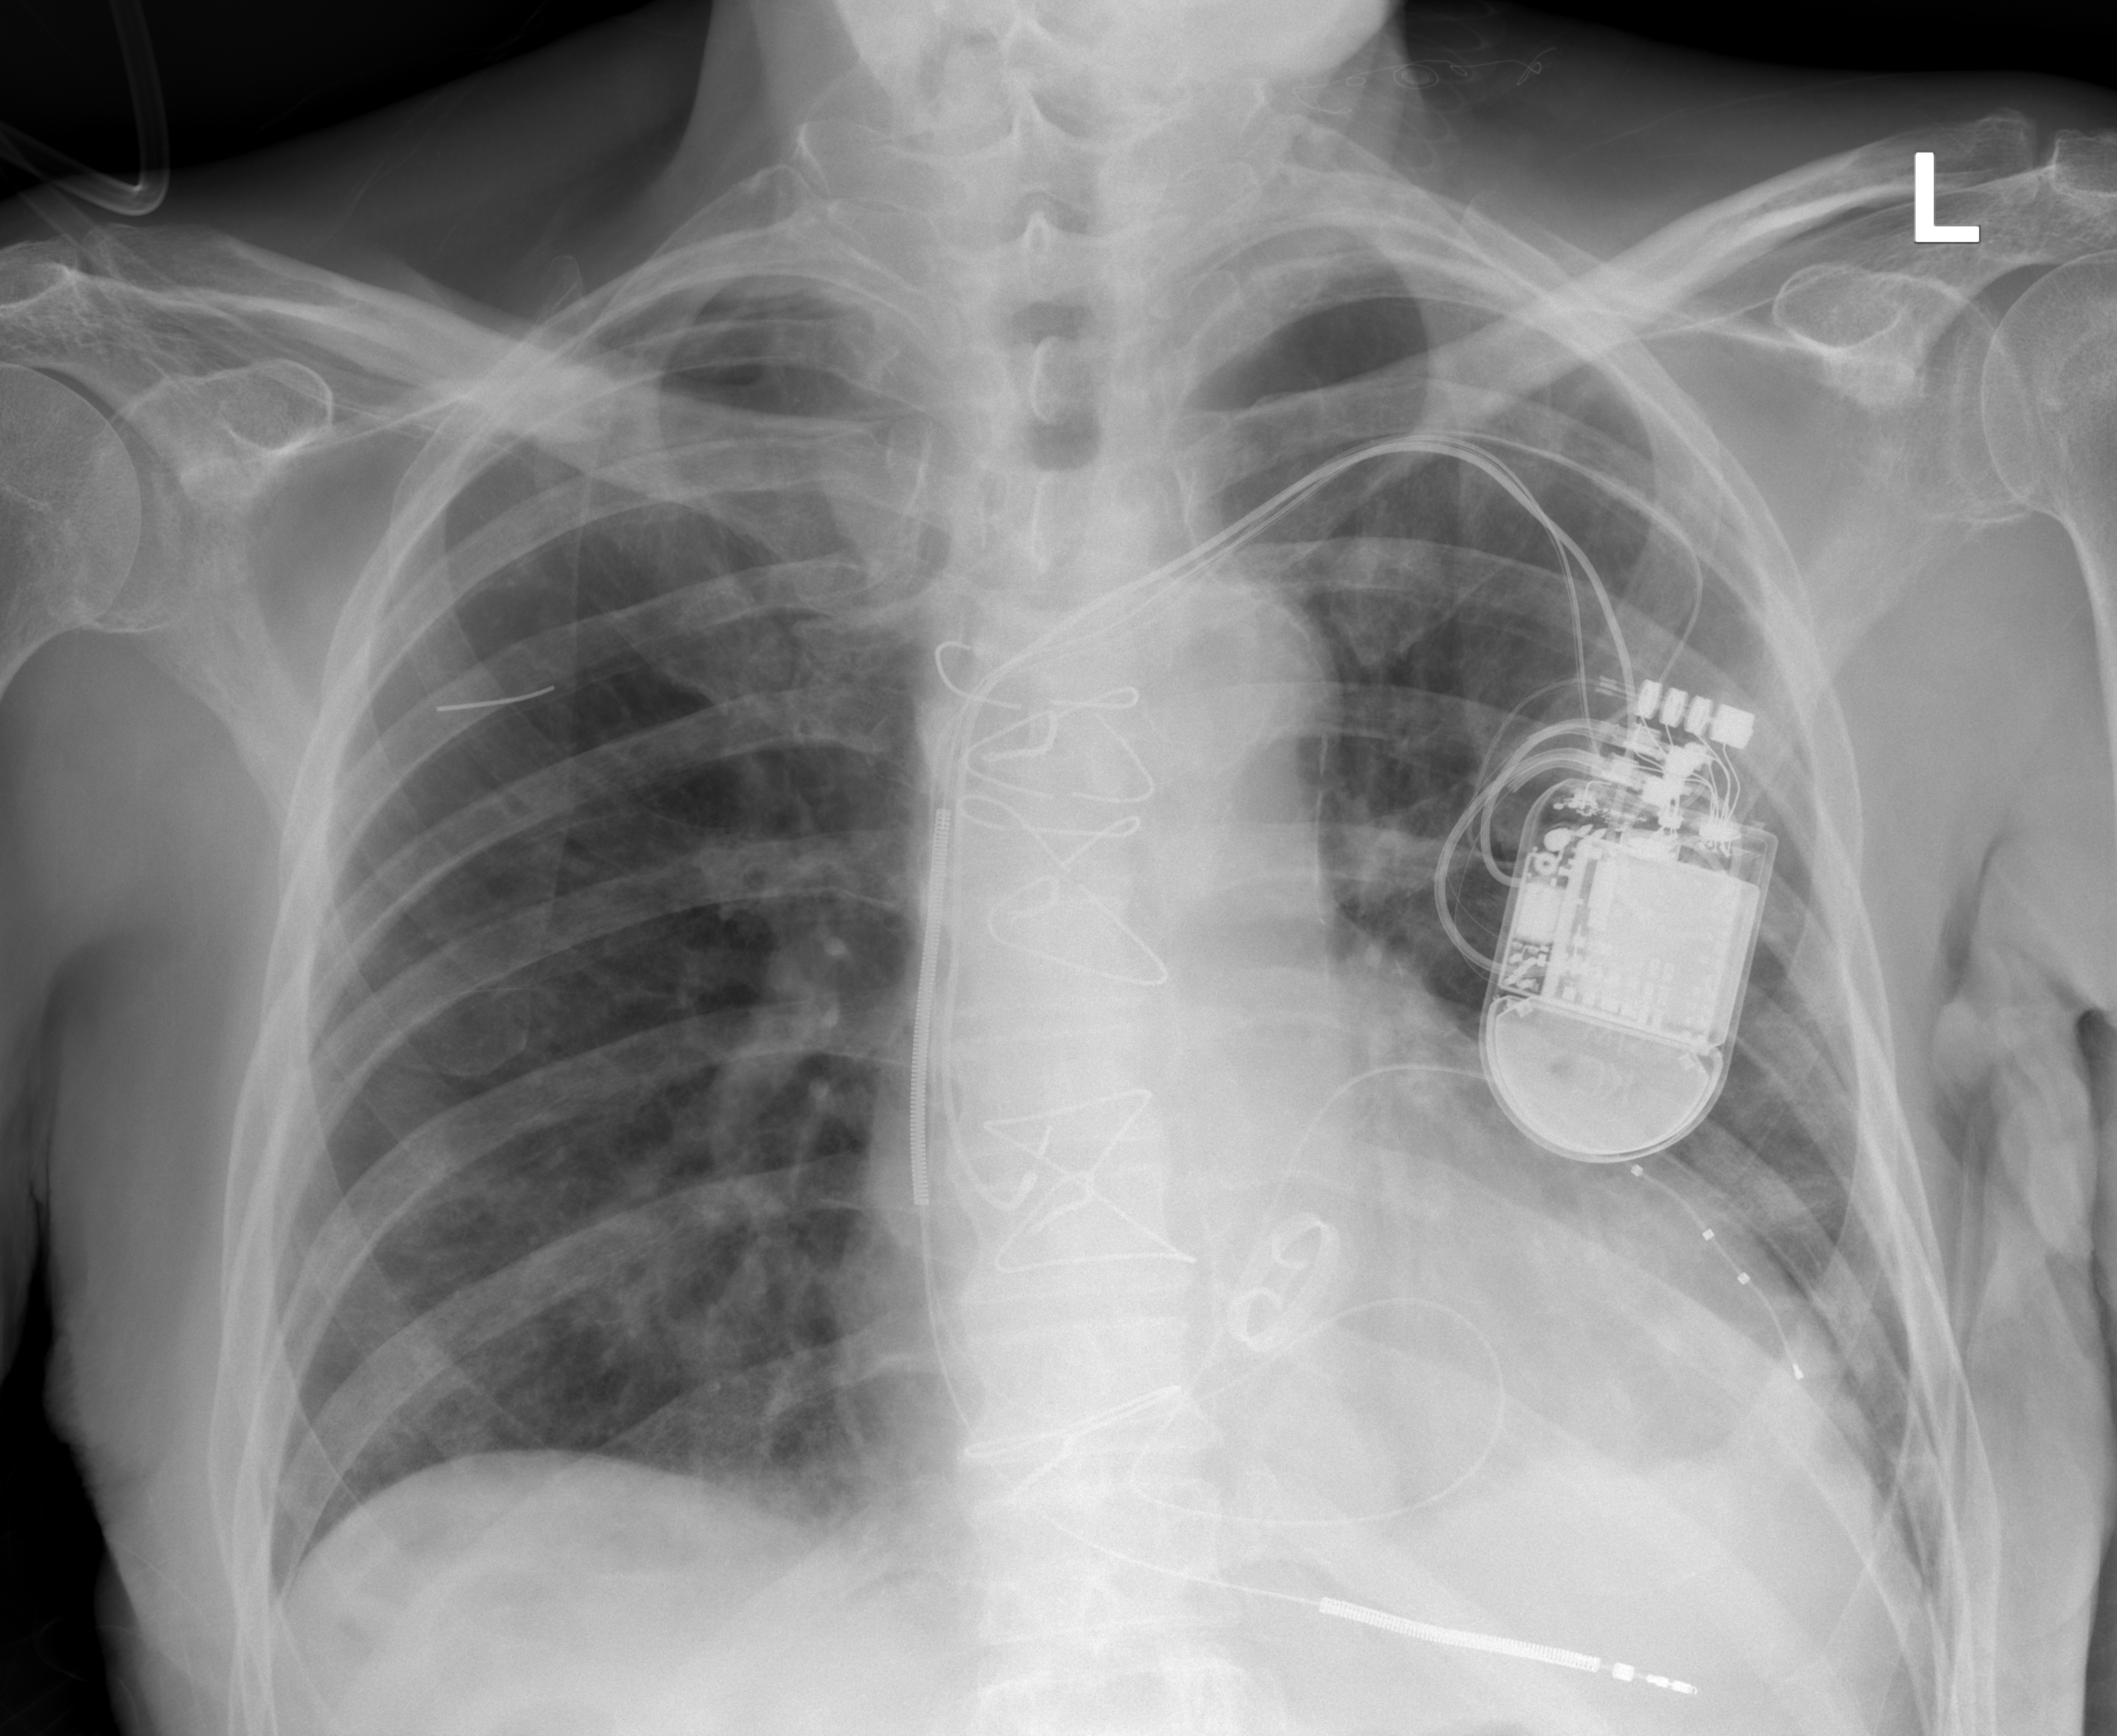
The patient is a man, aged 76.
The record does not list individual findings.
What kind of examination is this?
CXR, AP.
Laboratory testing of a nasopharyngeal swab was positive for SARS-CoV-2.
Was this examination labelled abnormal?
Yes. At least one radiological finding was recorded.